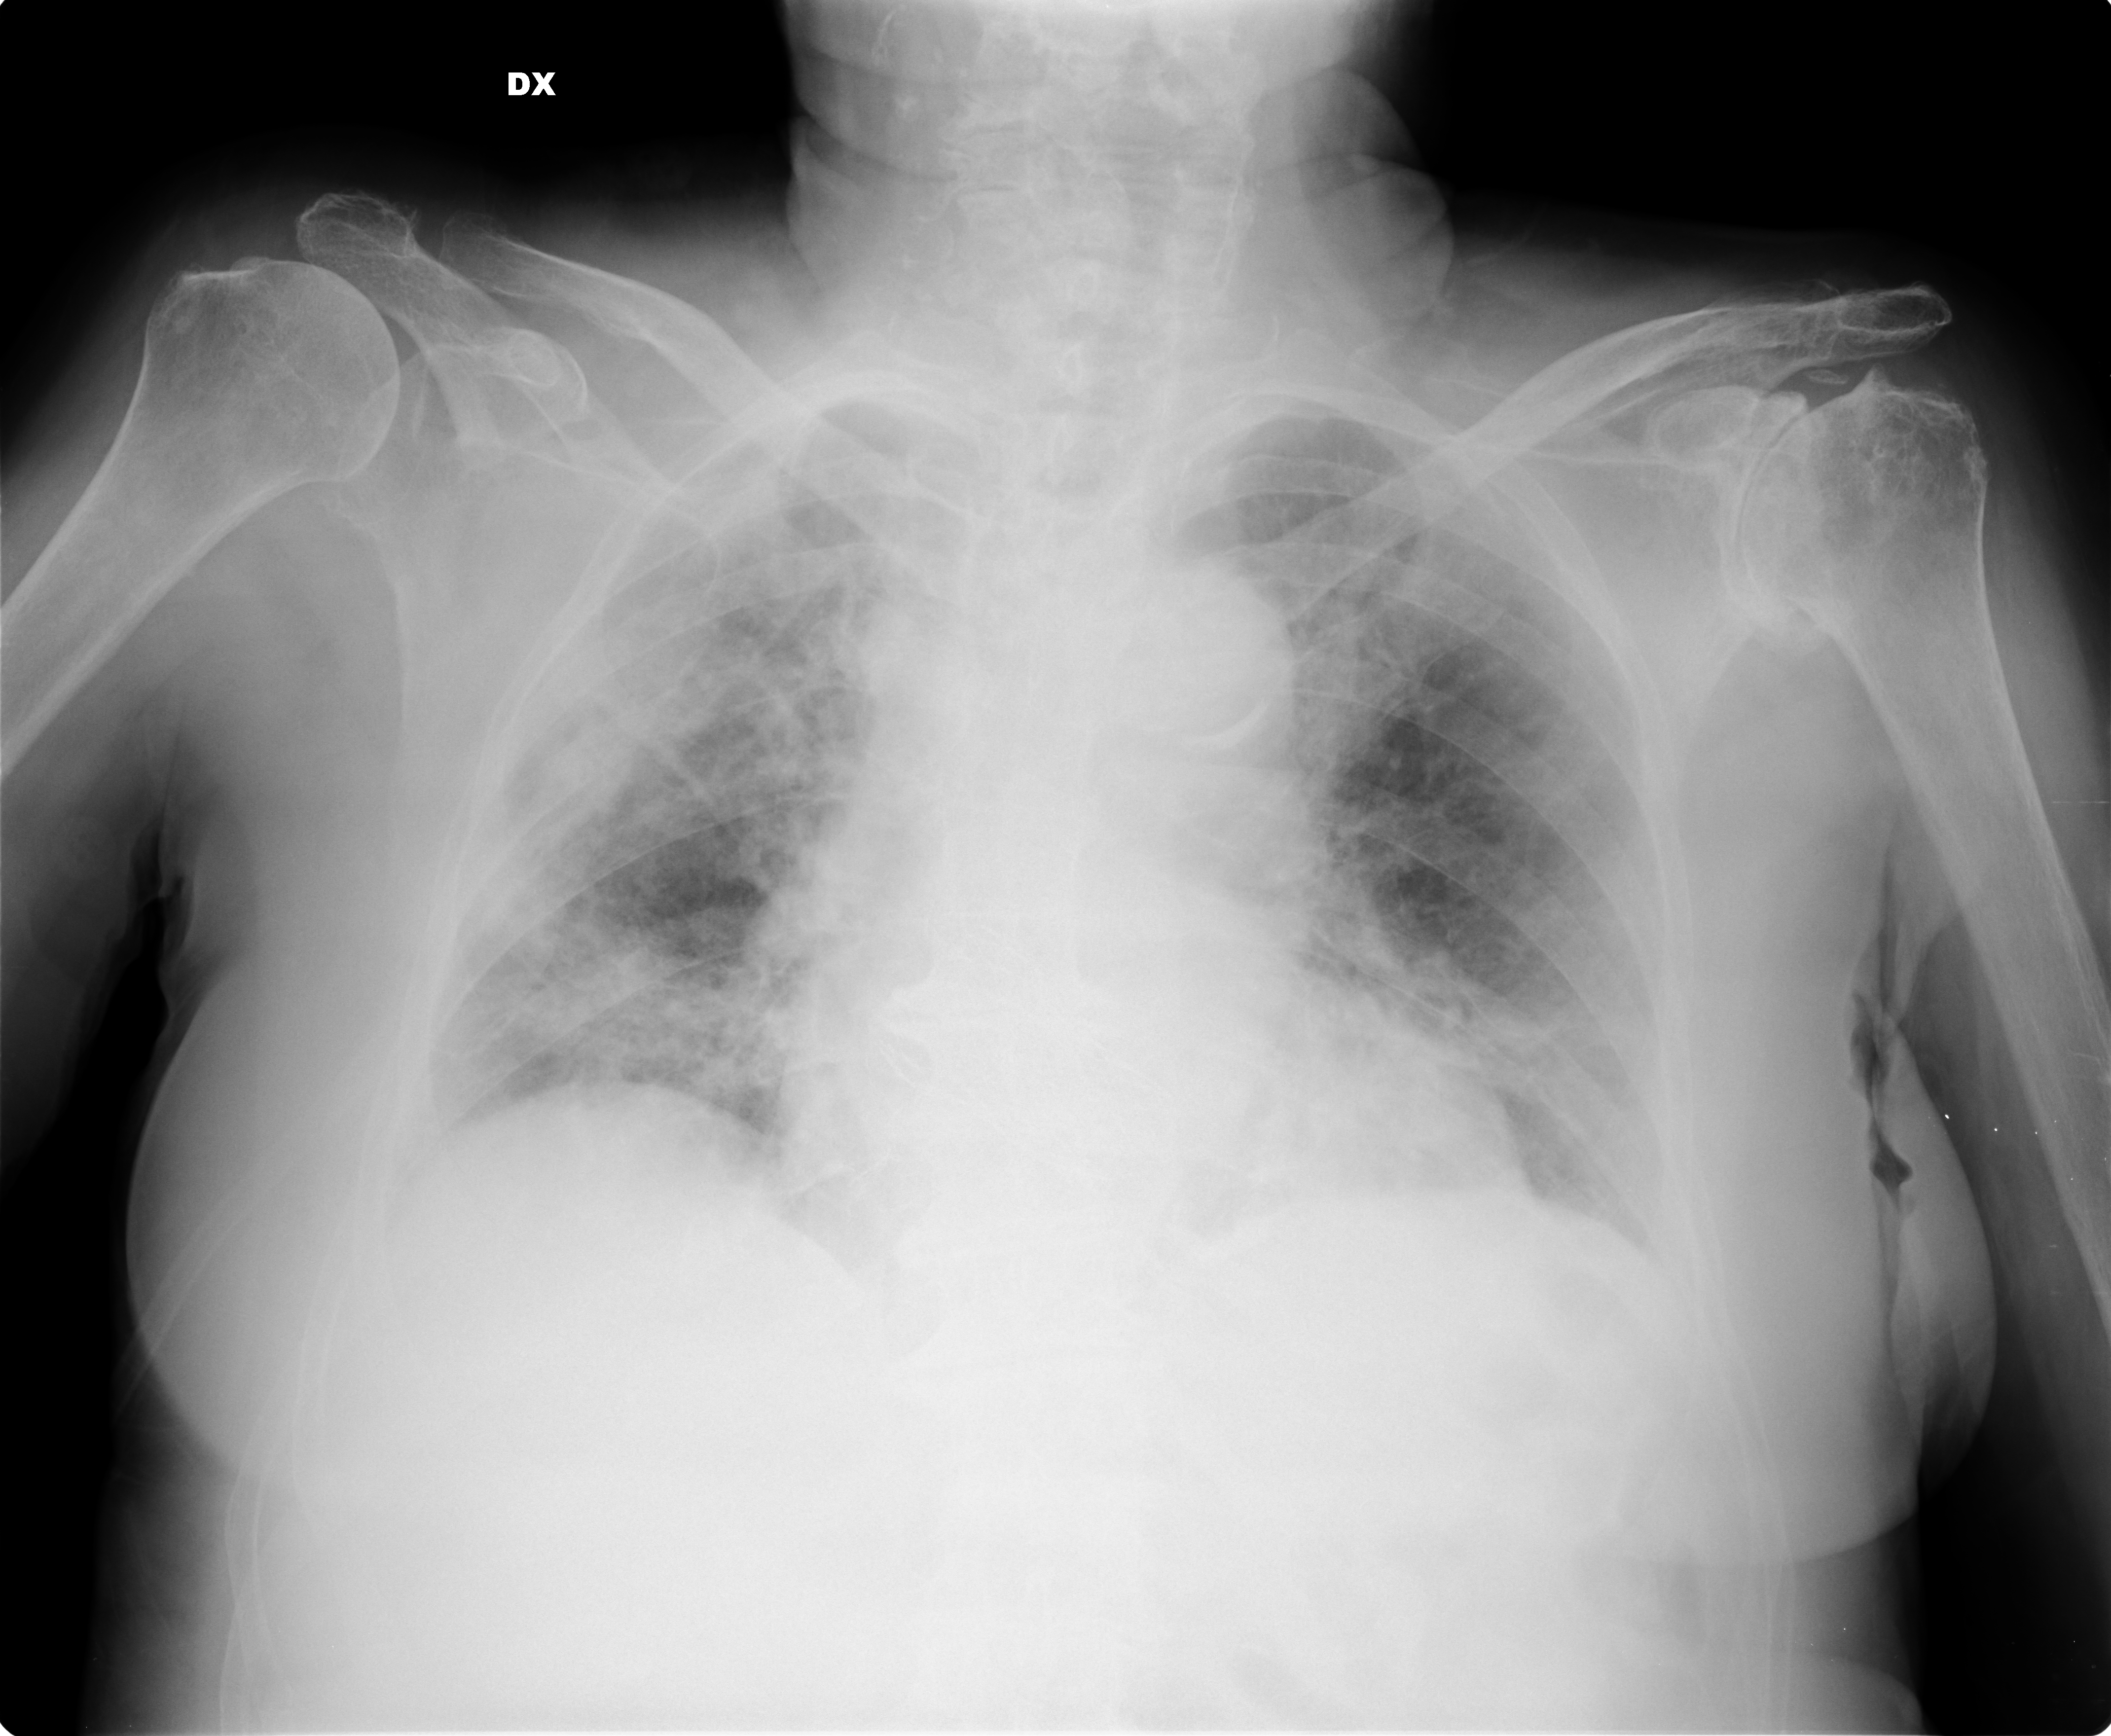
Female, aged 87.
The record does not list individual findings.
Examination: chest radiograph.
The patient tested positive for COVID-19 on a nasopharyngeal swab.
Radiologists recorded an abnormal finding.